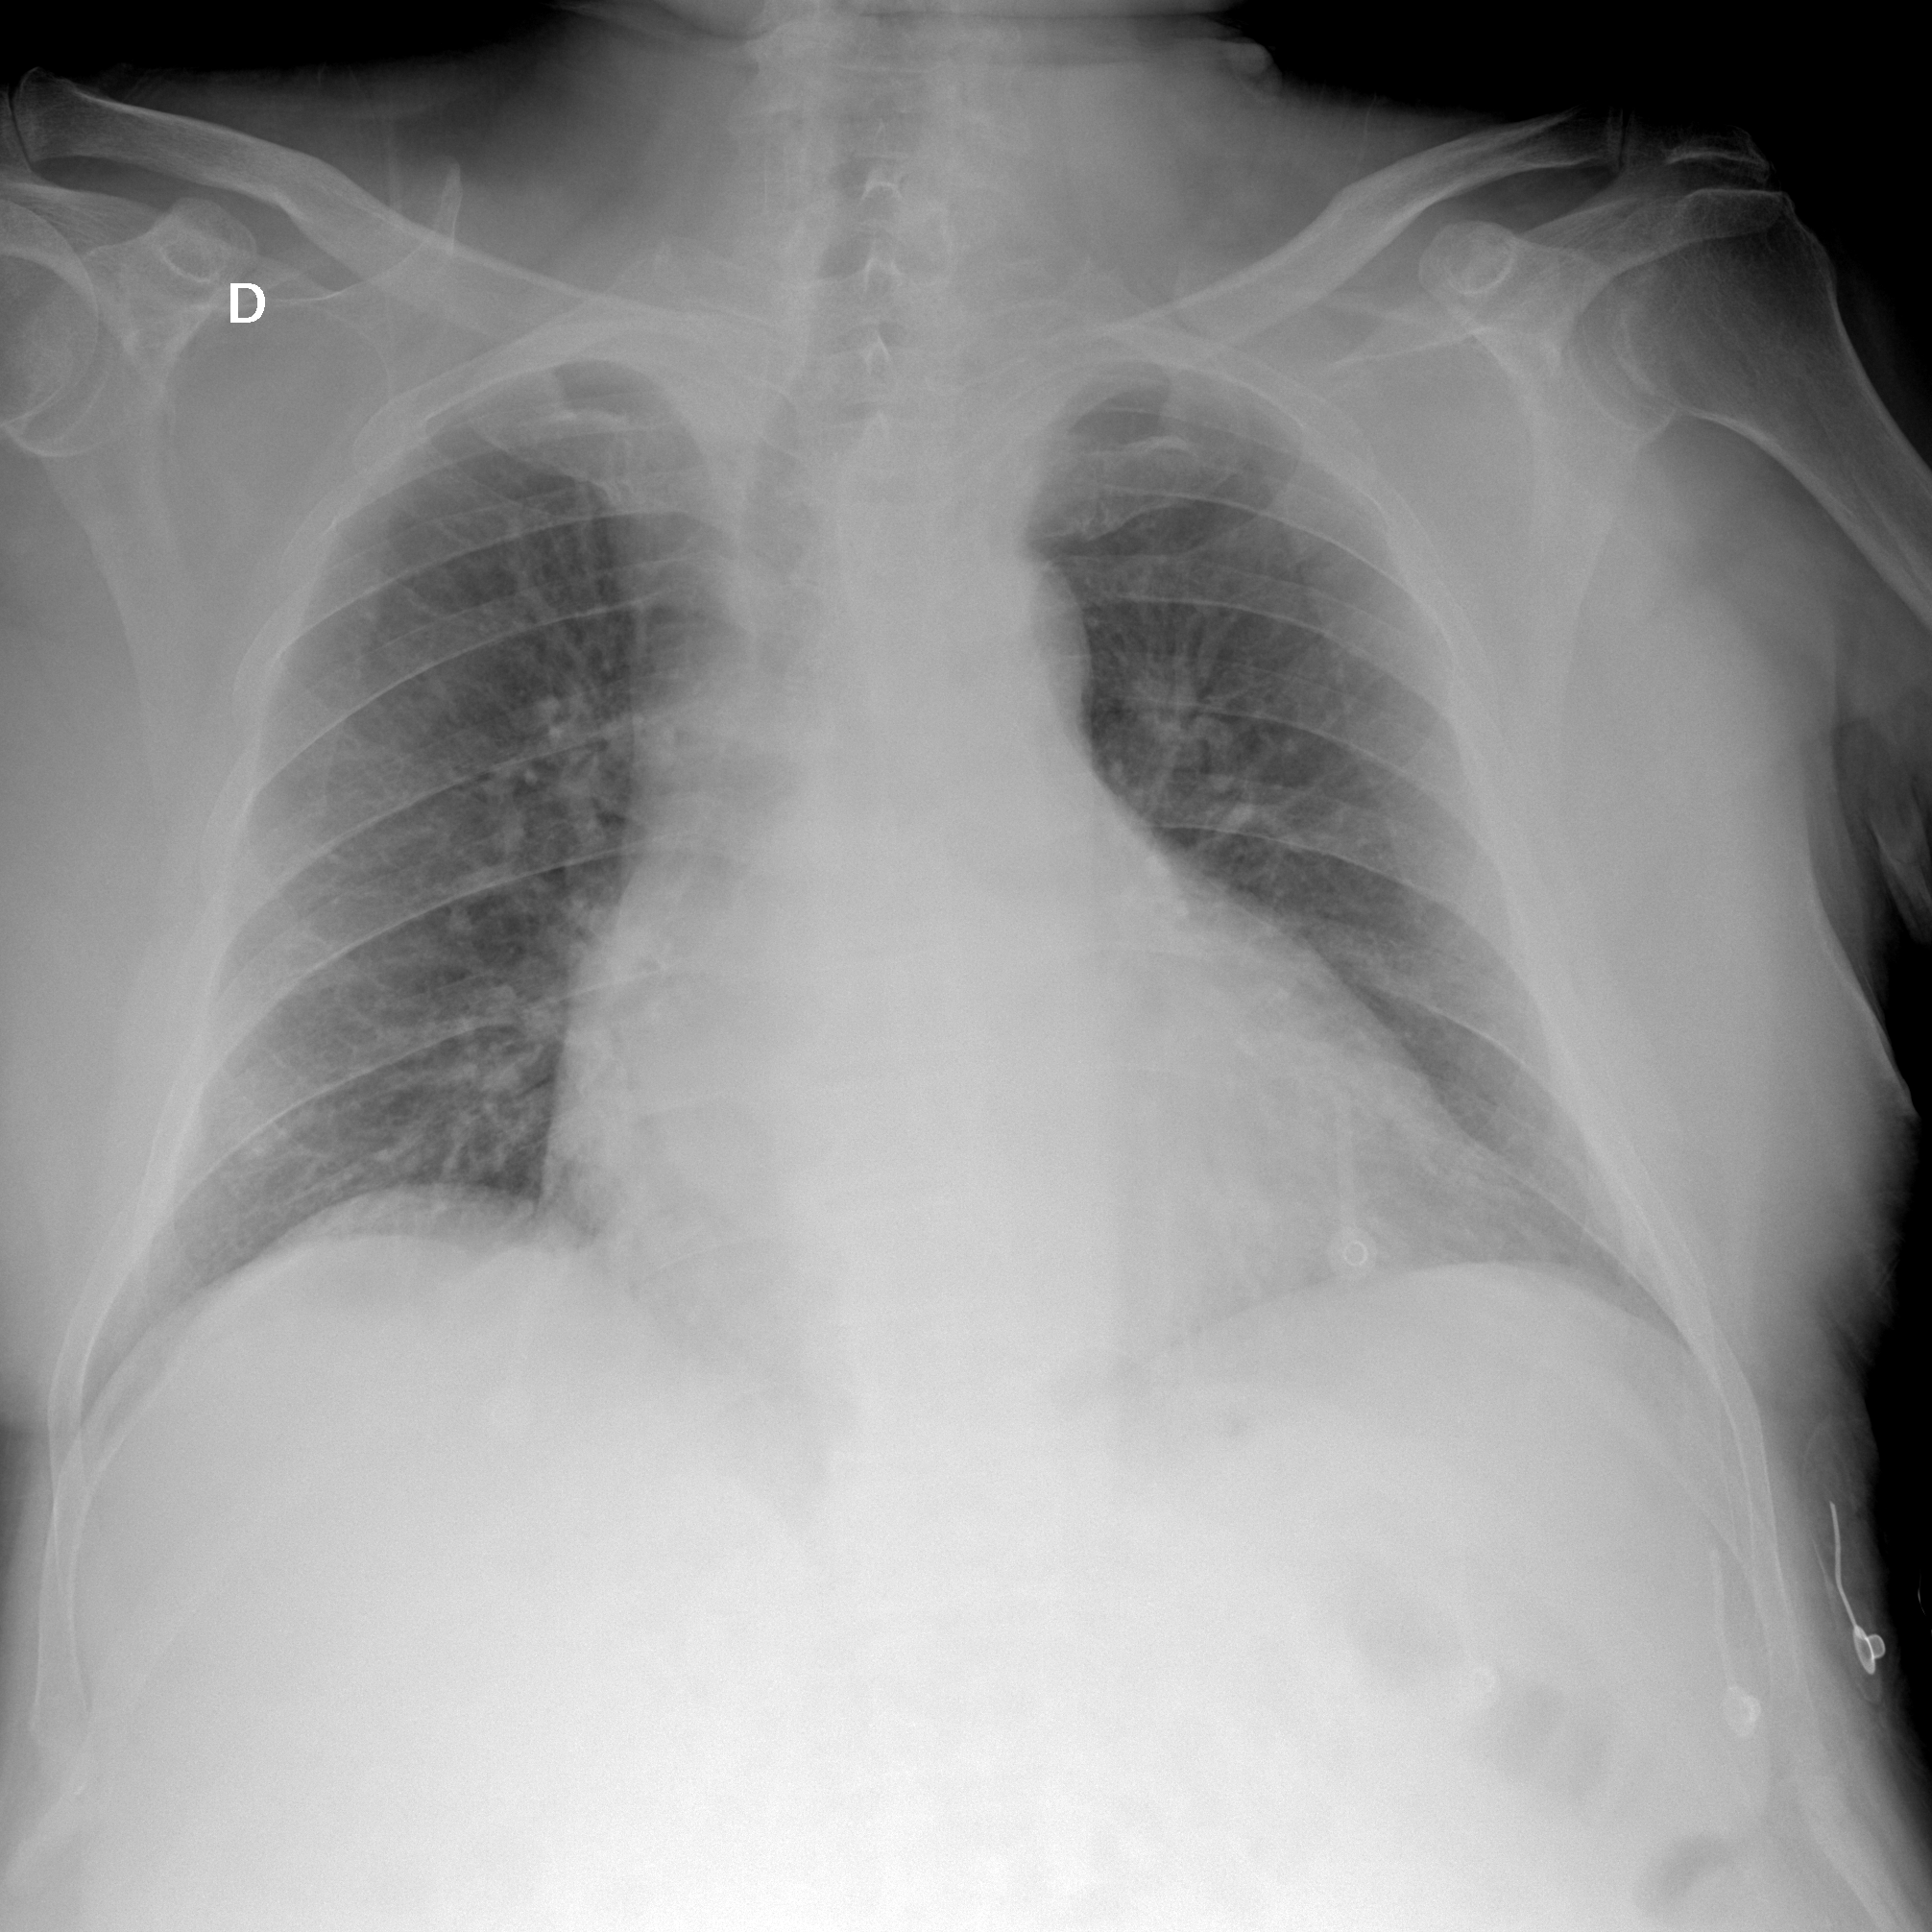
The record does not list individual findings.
CXR, AP.
A nasopharyngeal swab did not detect SARS-CoV-2 in this patient.
The examination was classed as showing no apparent lung pathology.